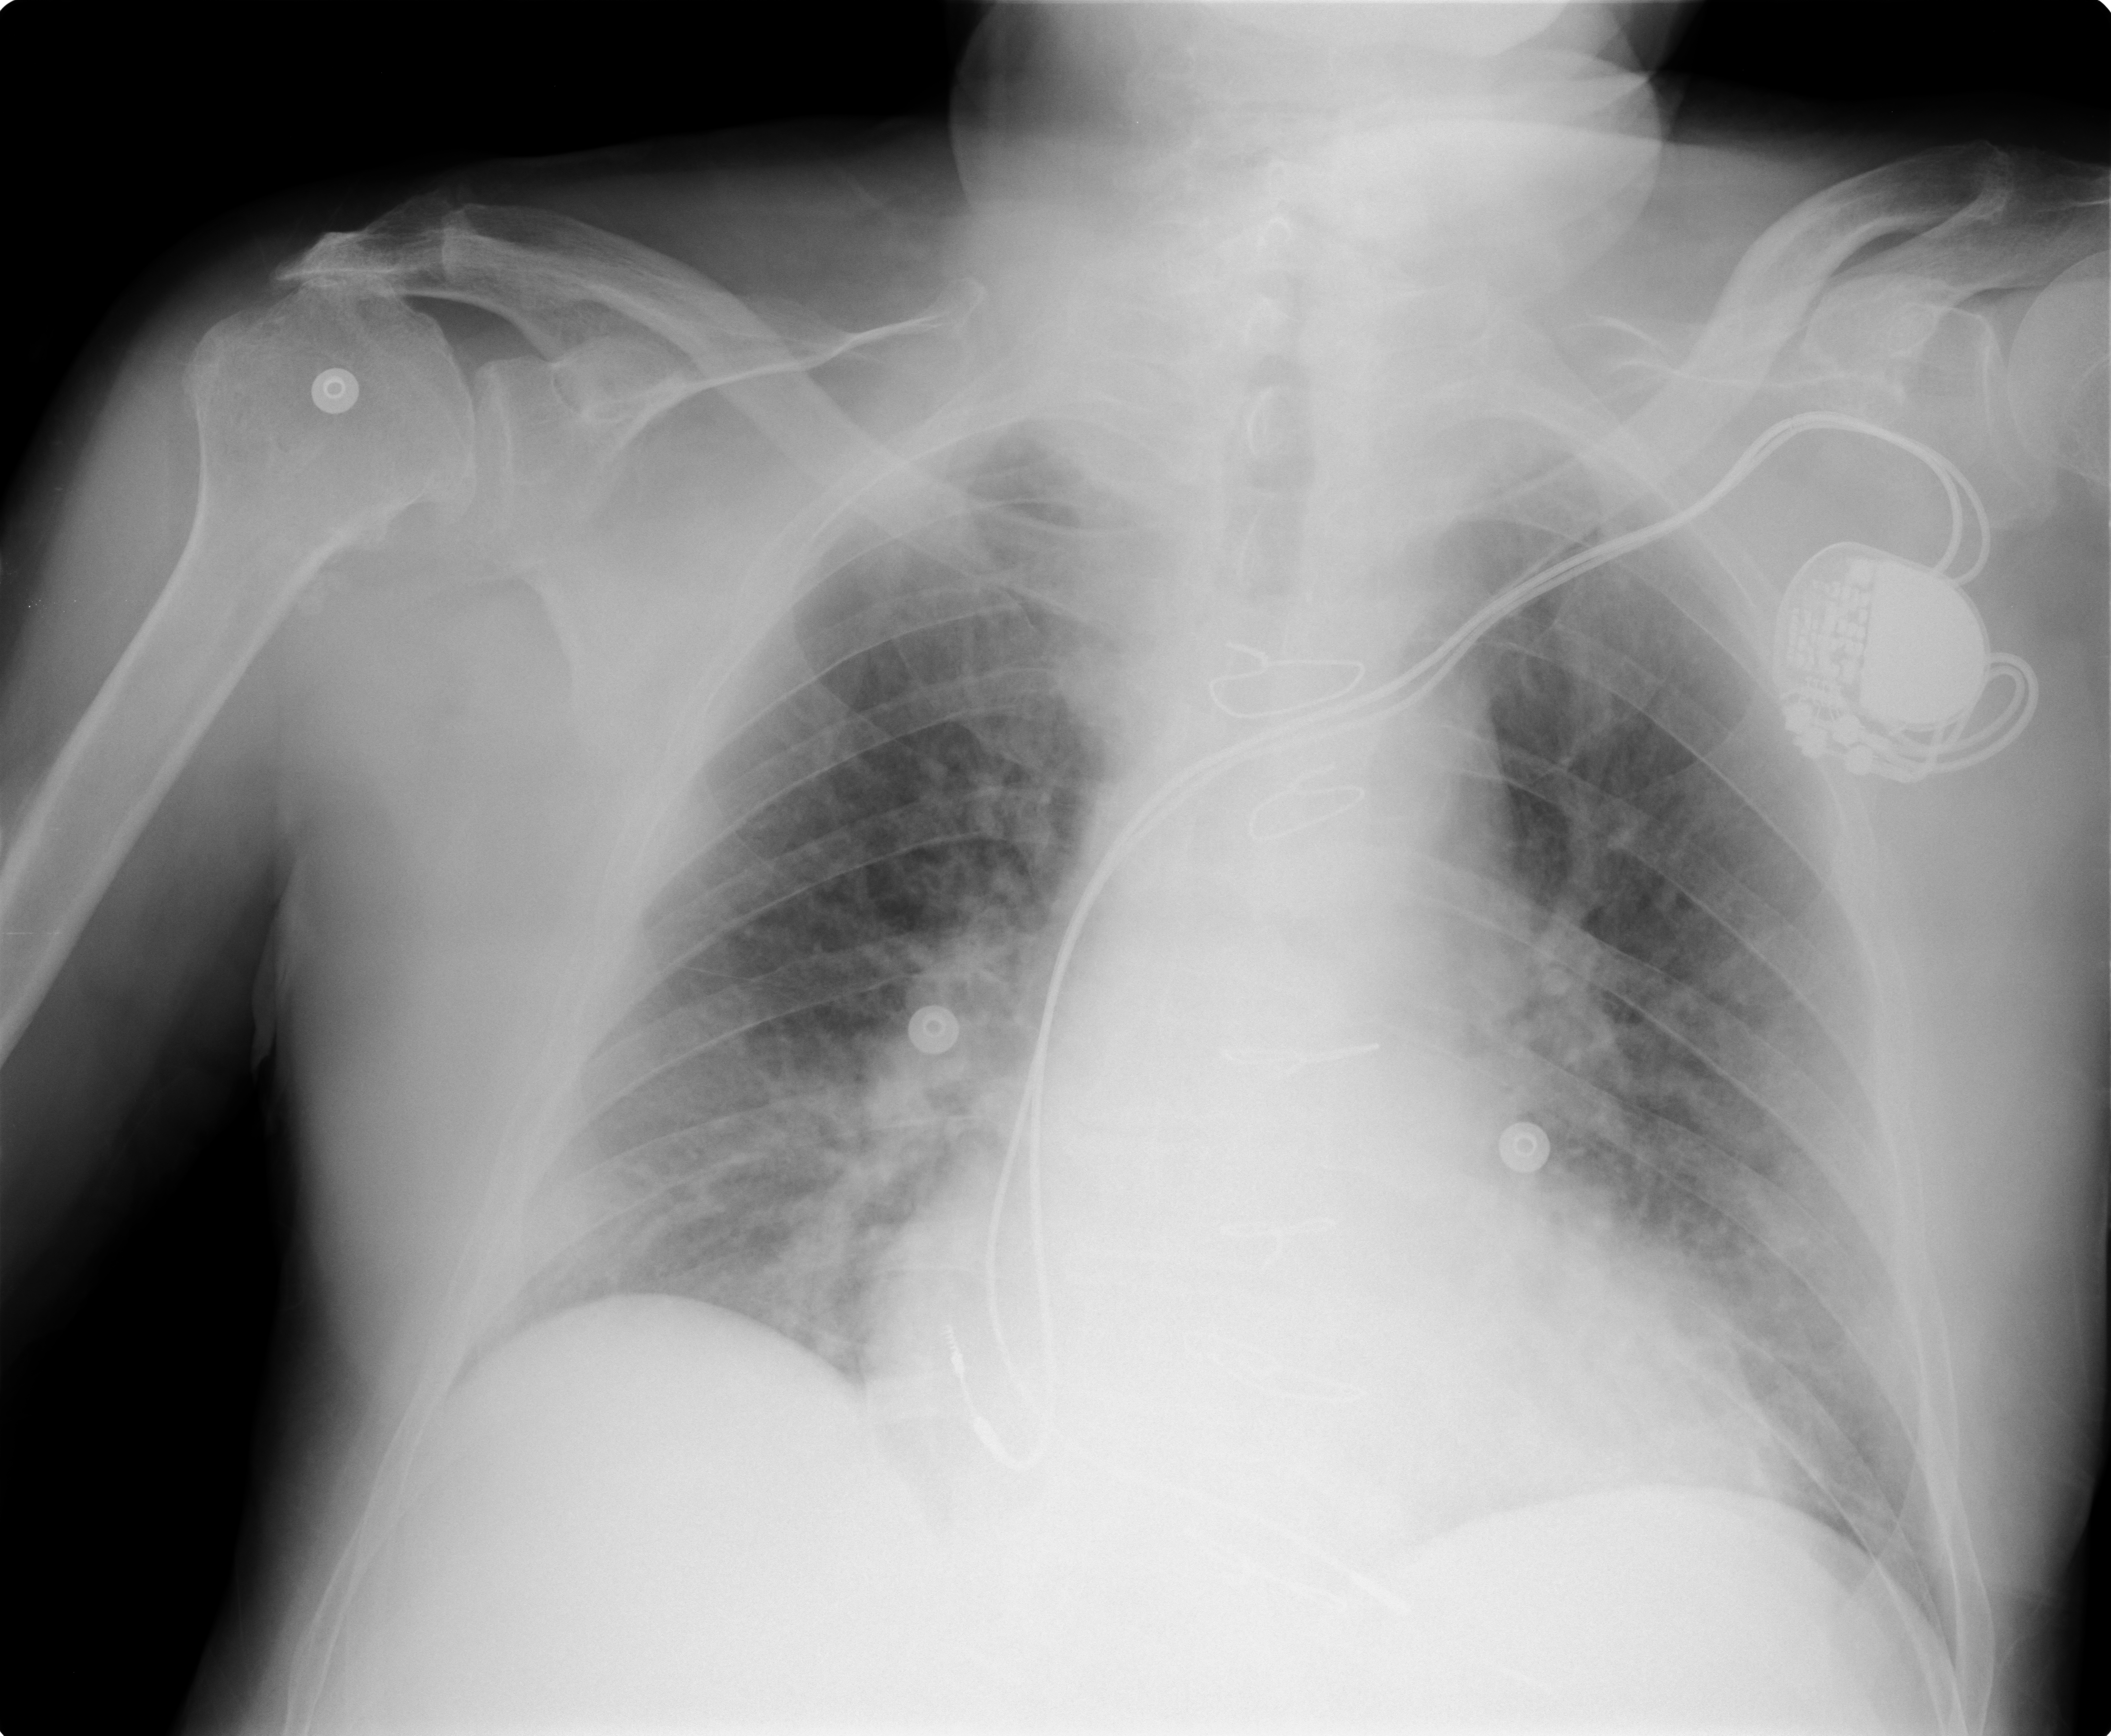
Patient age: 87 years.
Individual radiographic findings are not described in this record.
Examination: chest X-ray
Sex: male
COVID-19 swab: positive (virus detected)
Radiologist review: radiological finding recorded